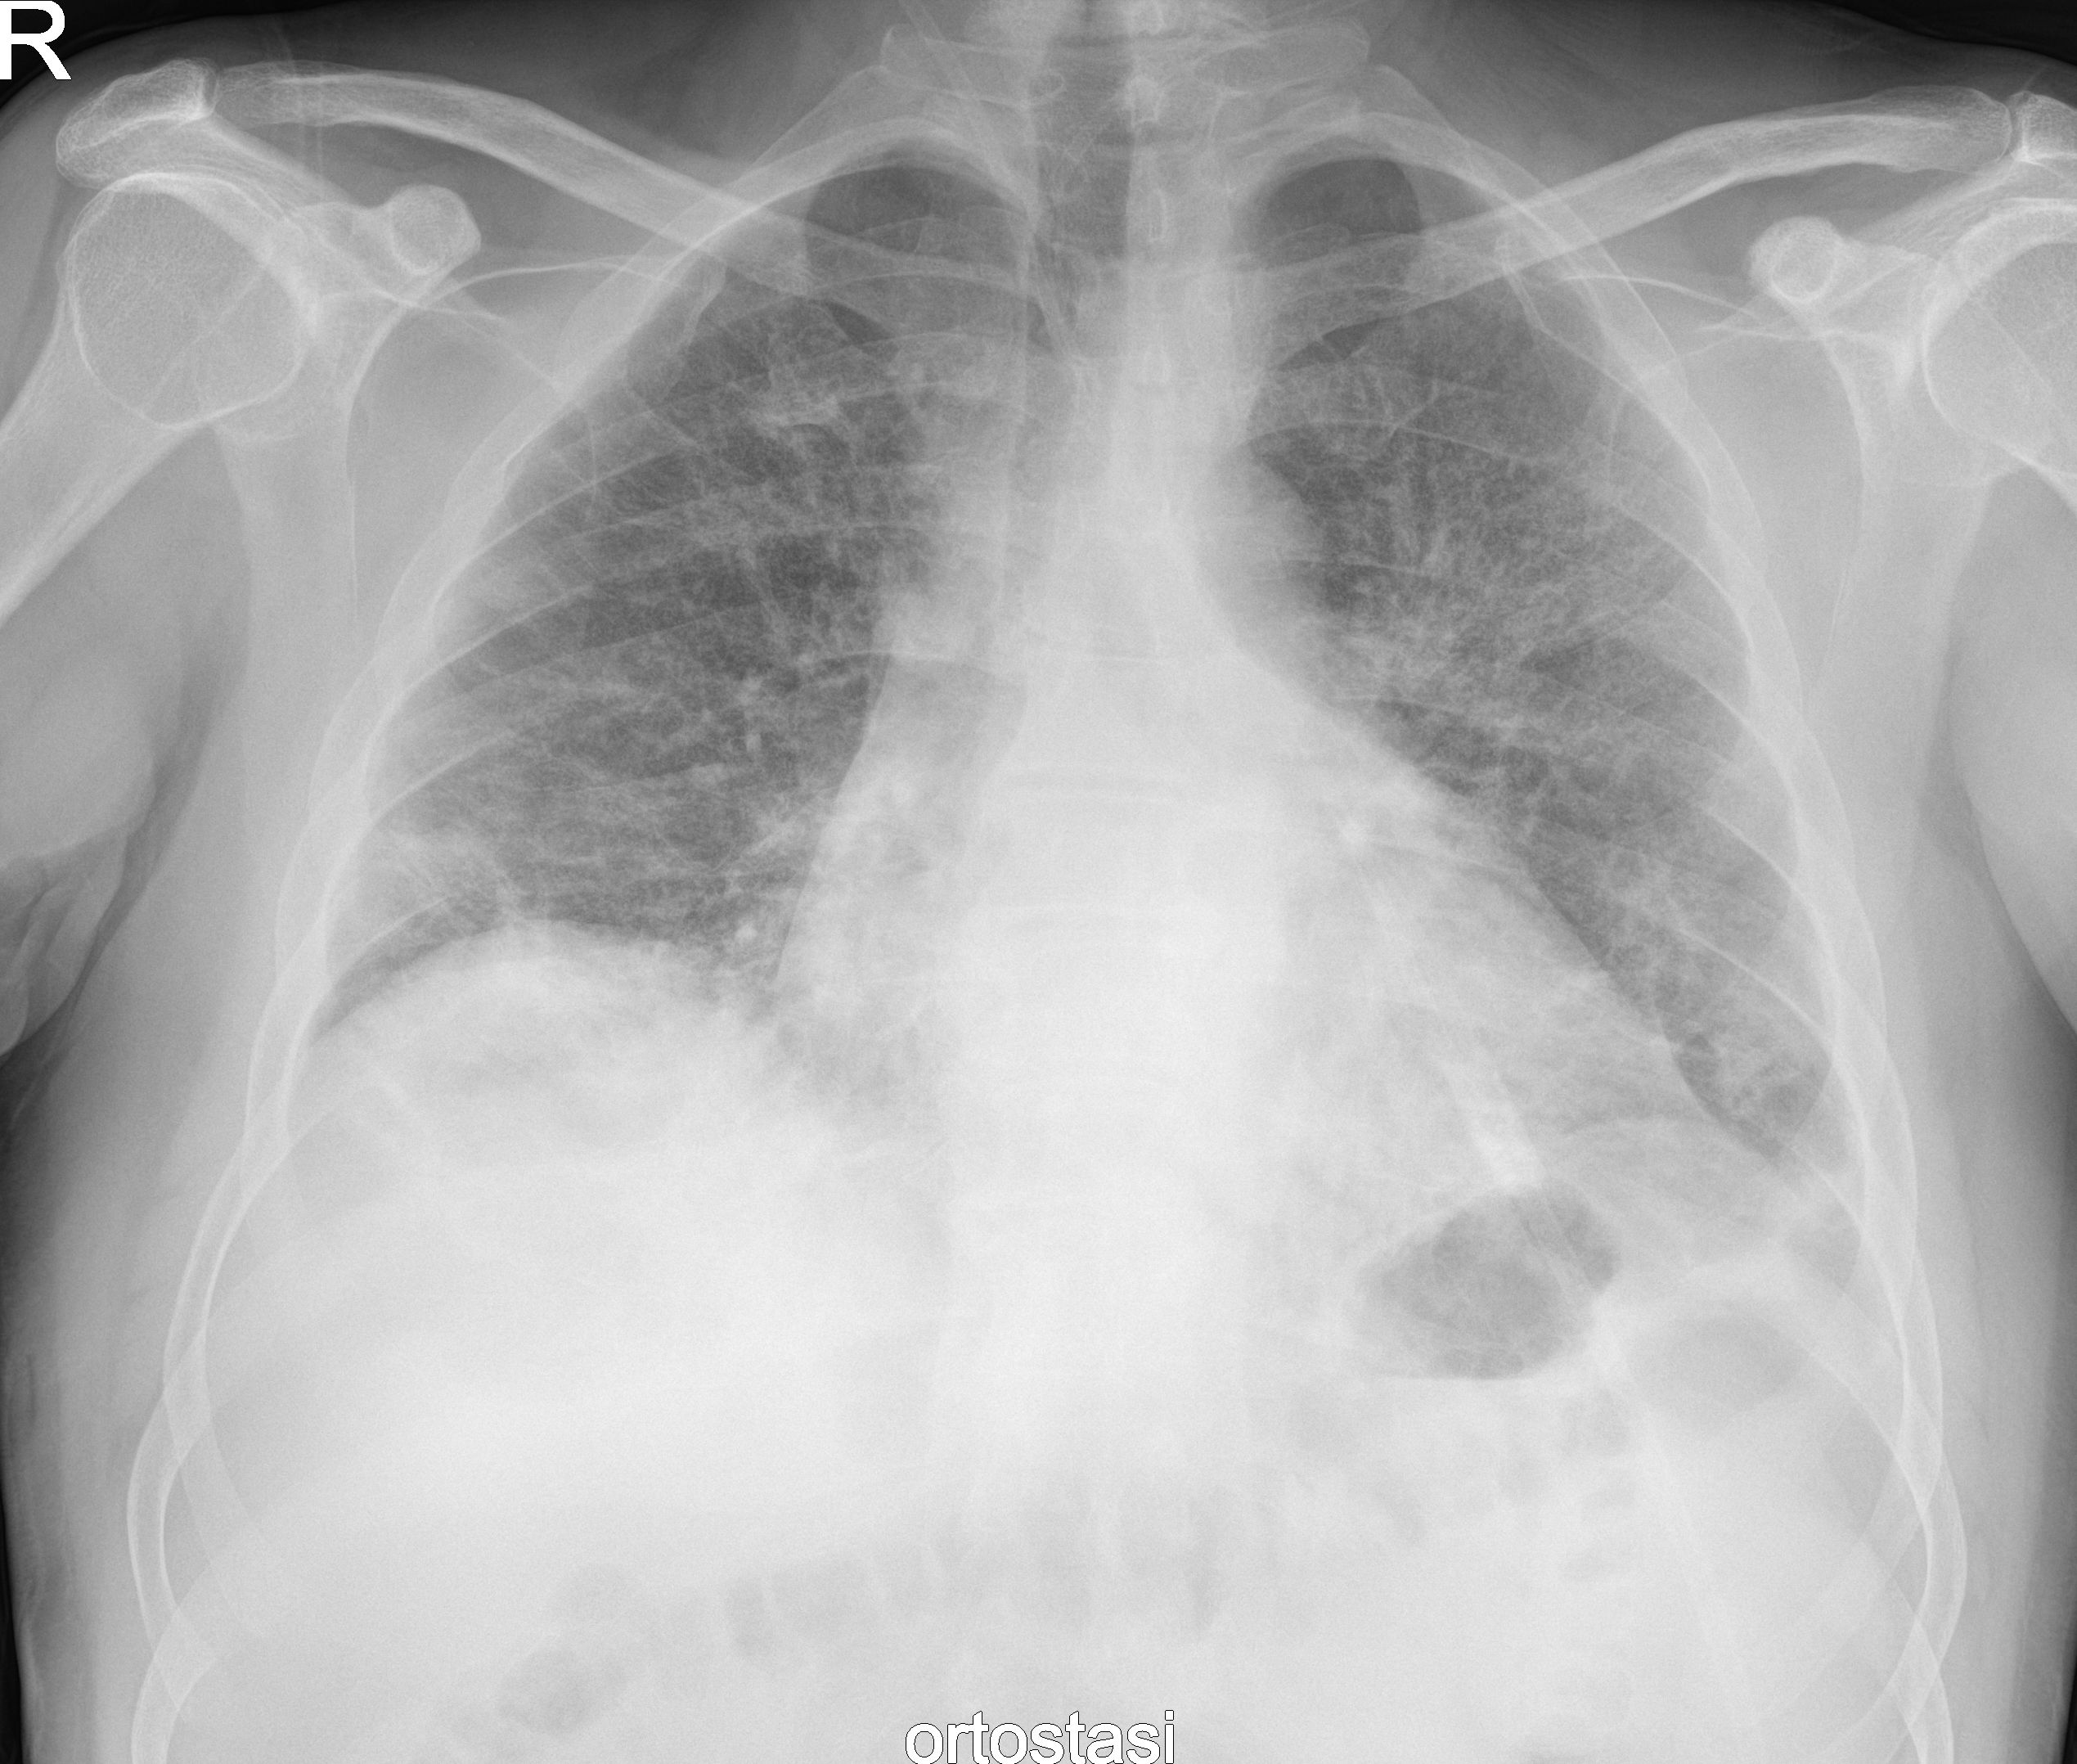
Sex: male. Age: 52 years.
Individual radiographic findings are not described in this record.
Plain film of the chest, PA (posteroanterior) view.
A nasopharyngeal swab confirmed SARS-CoV-2 infection in this patient.